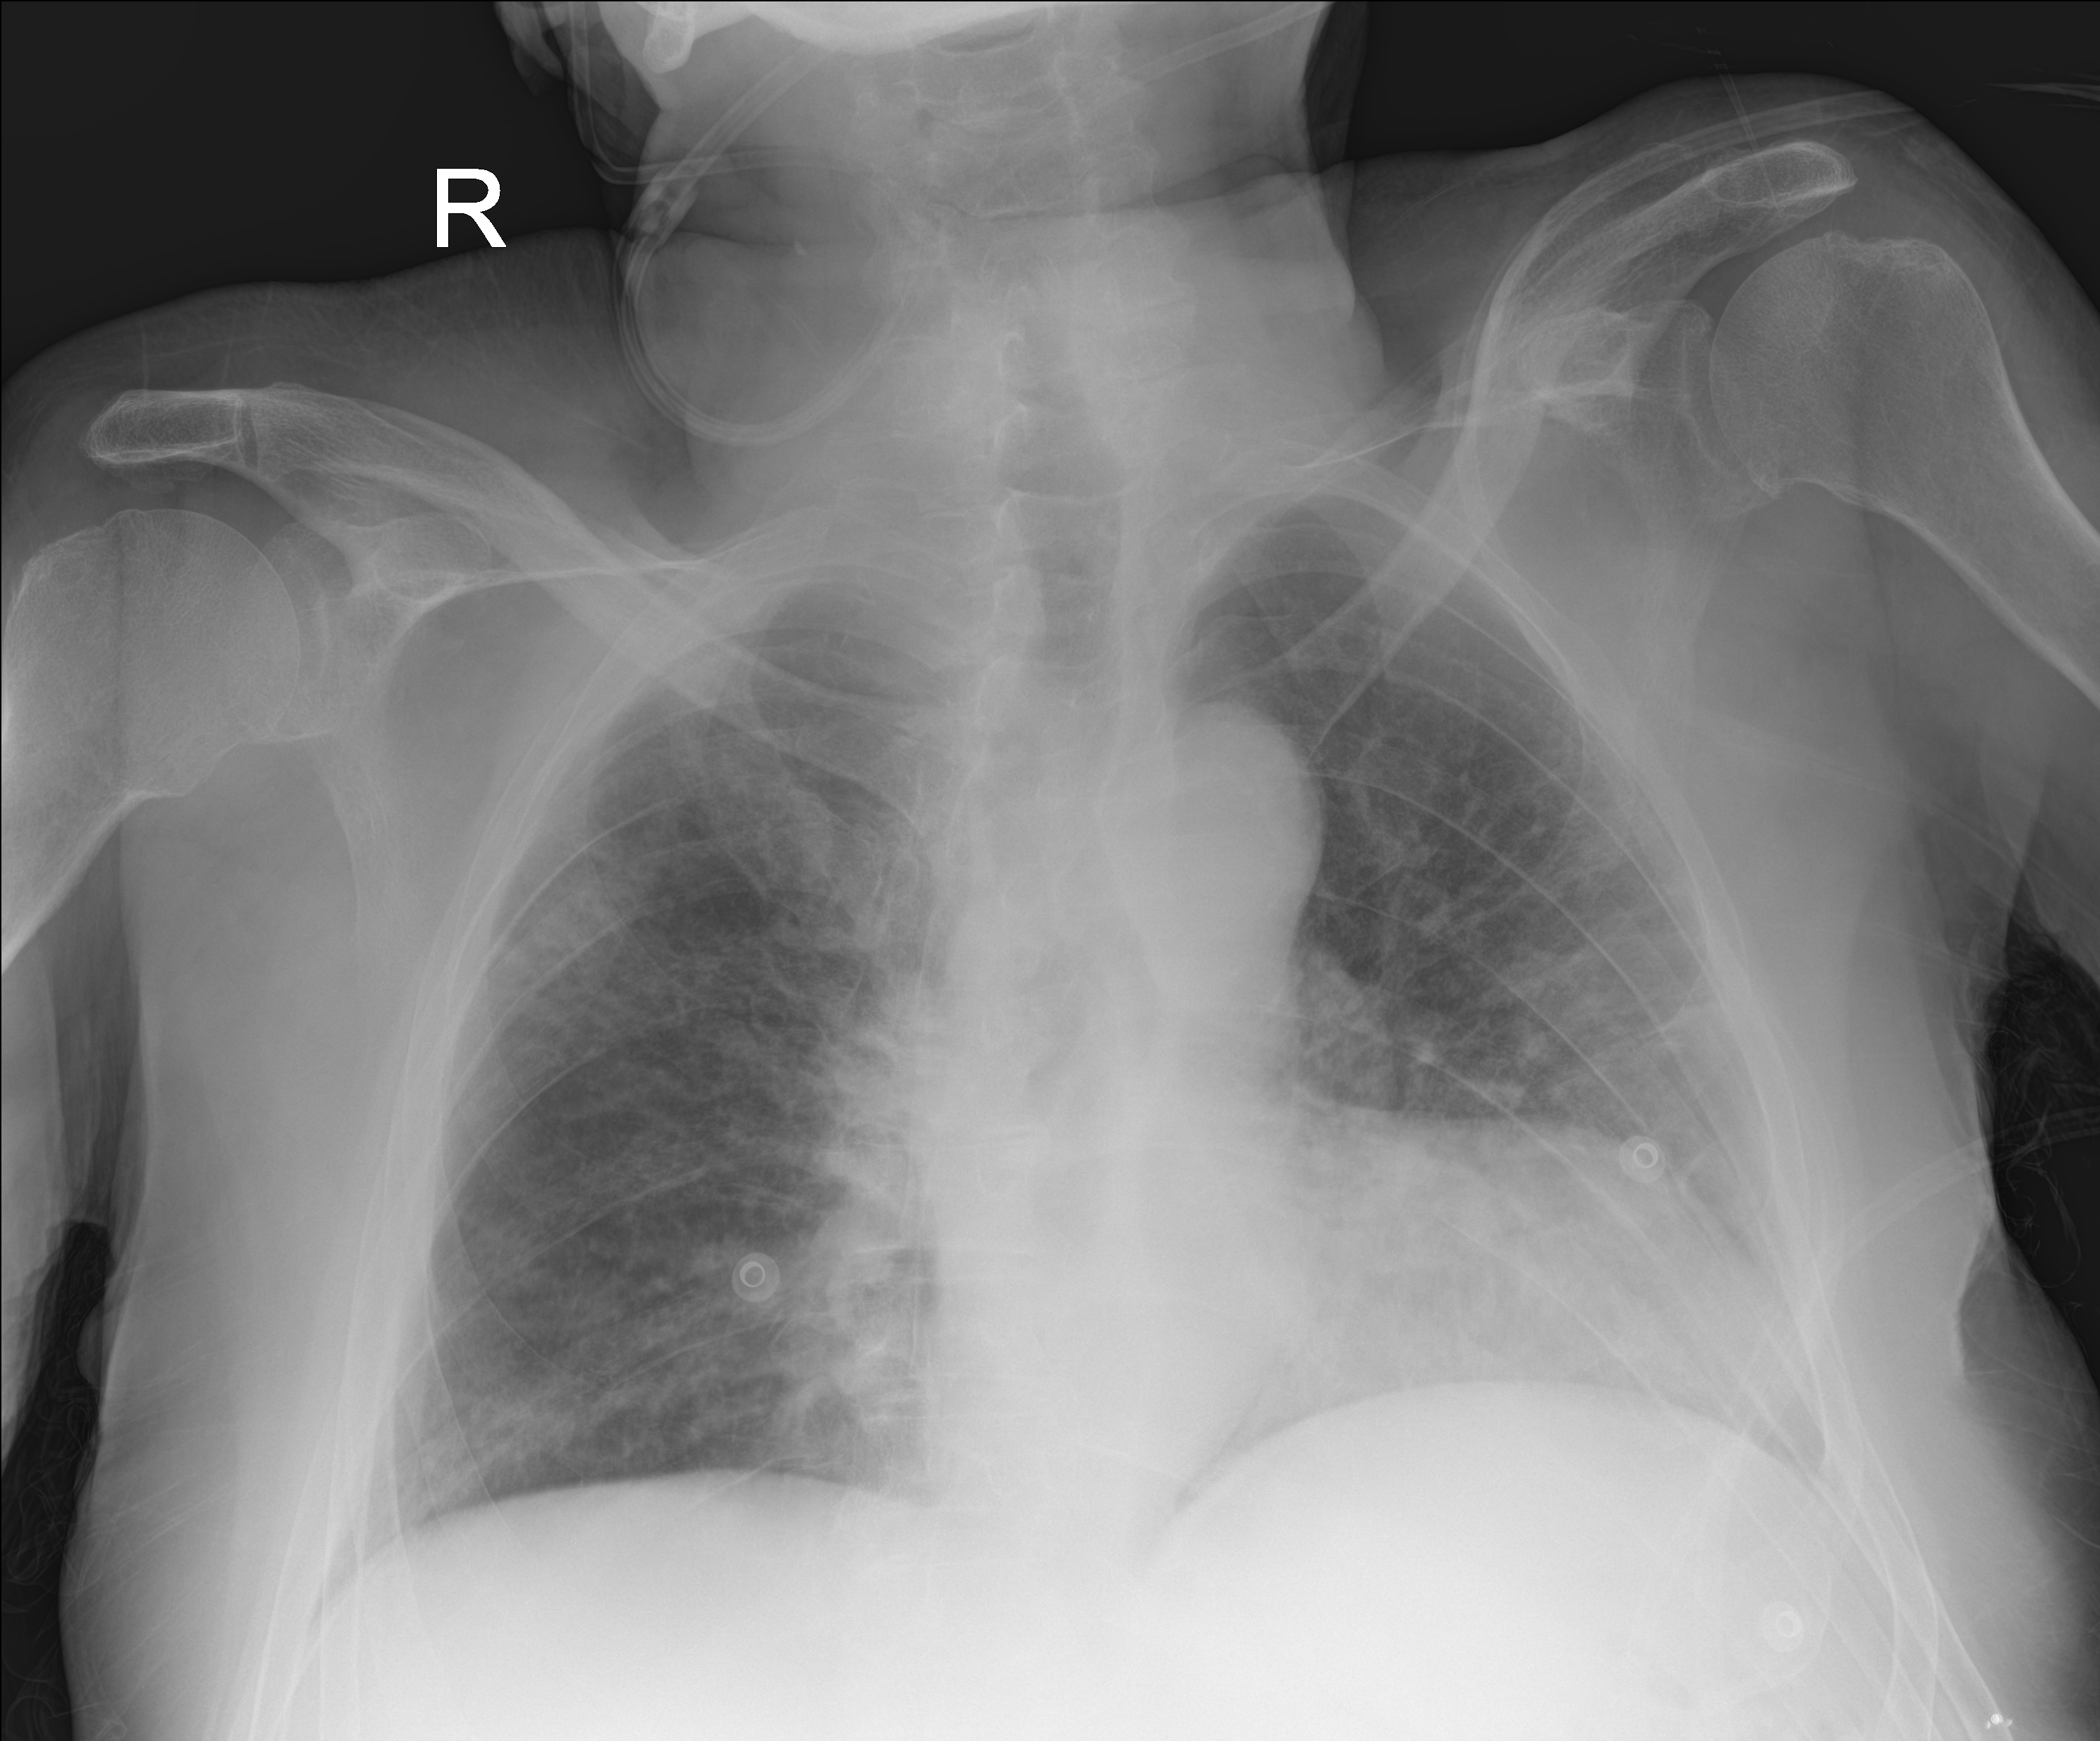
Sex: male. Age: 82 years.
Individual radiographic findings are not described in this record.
This is a chest radiograph in the AP (anteroposterior) projection.
A nasopharyngeal swab confirmed SARS-CoV-2 infection in this patient.